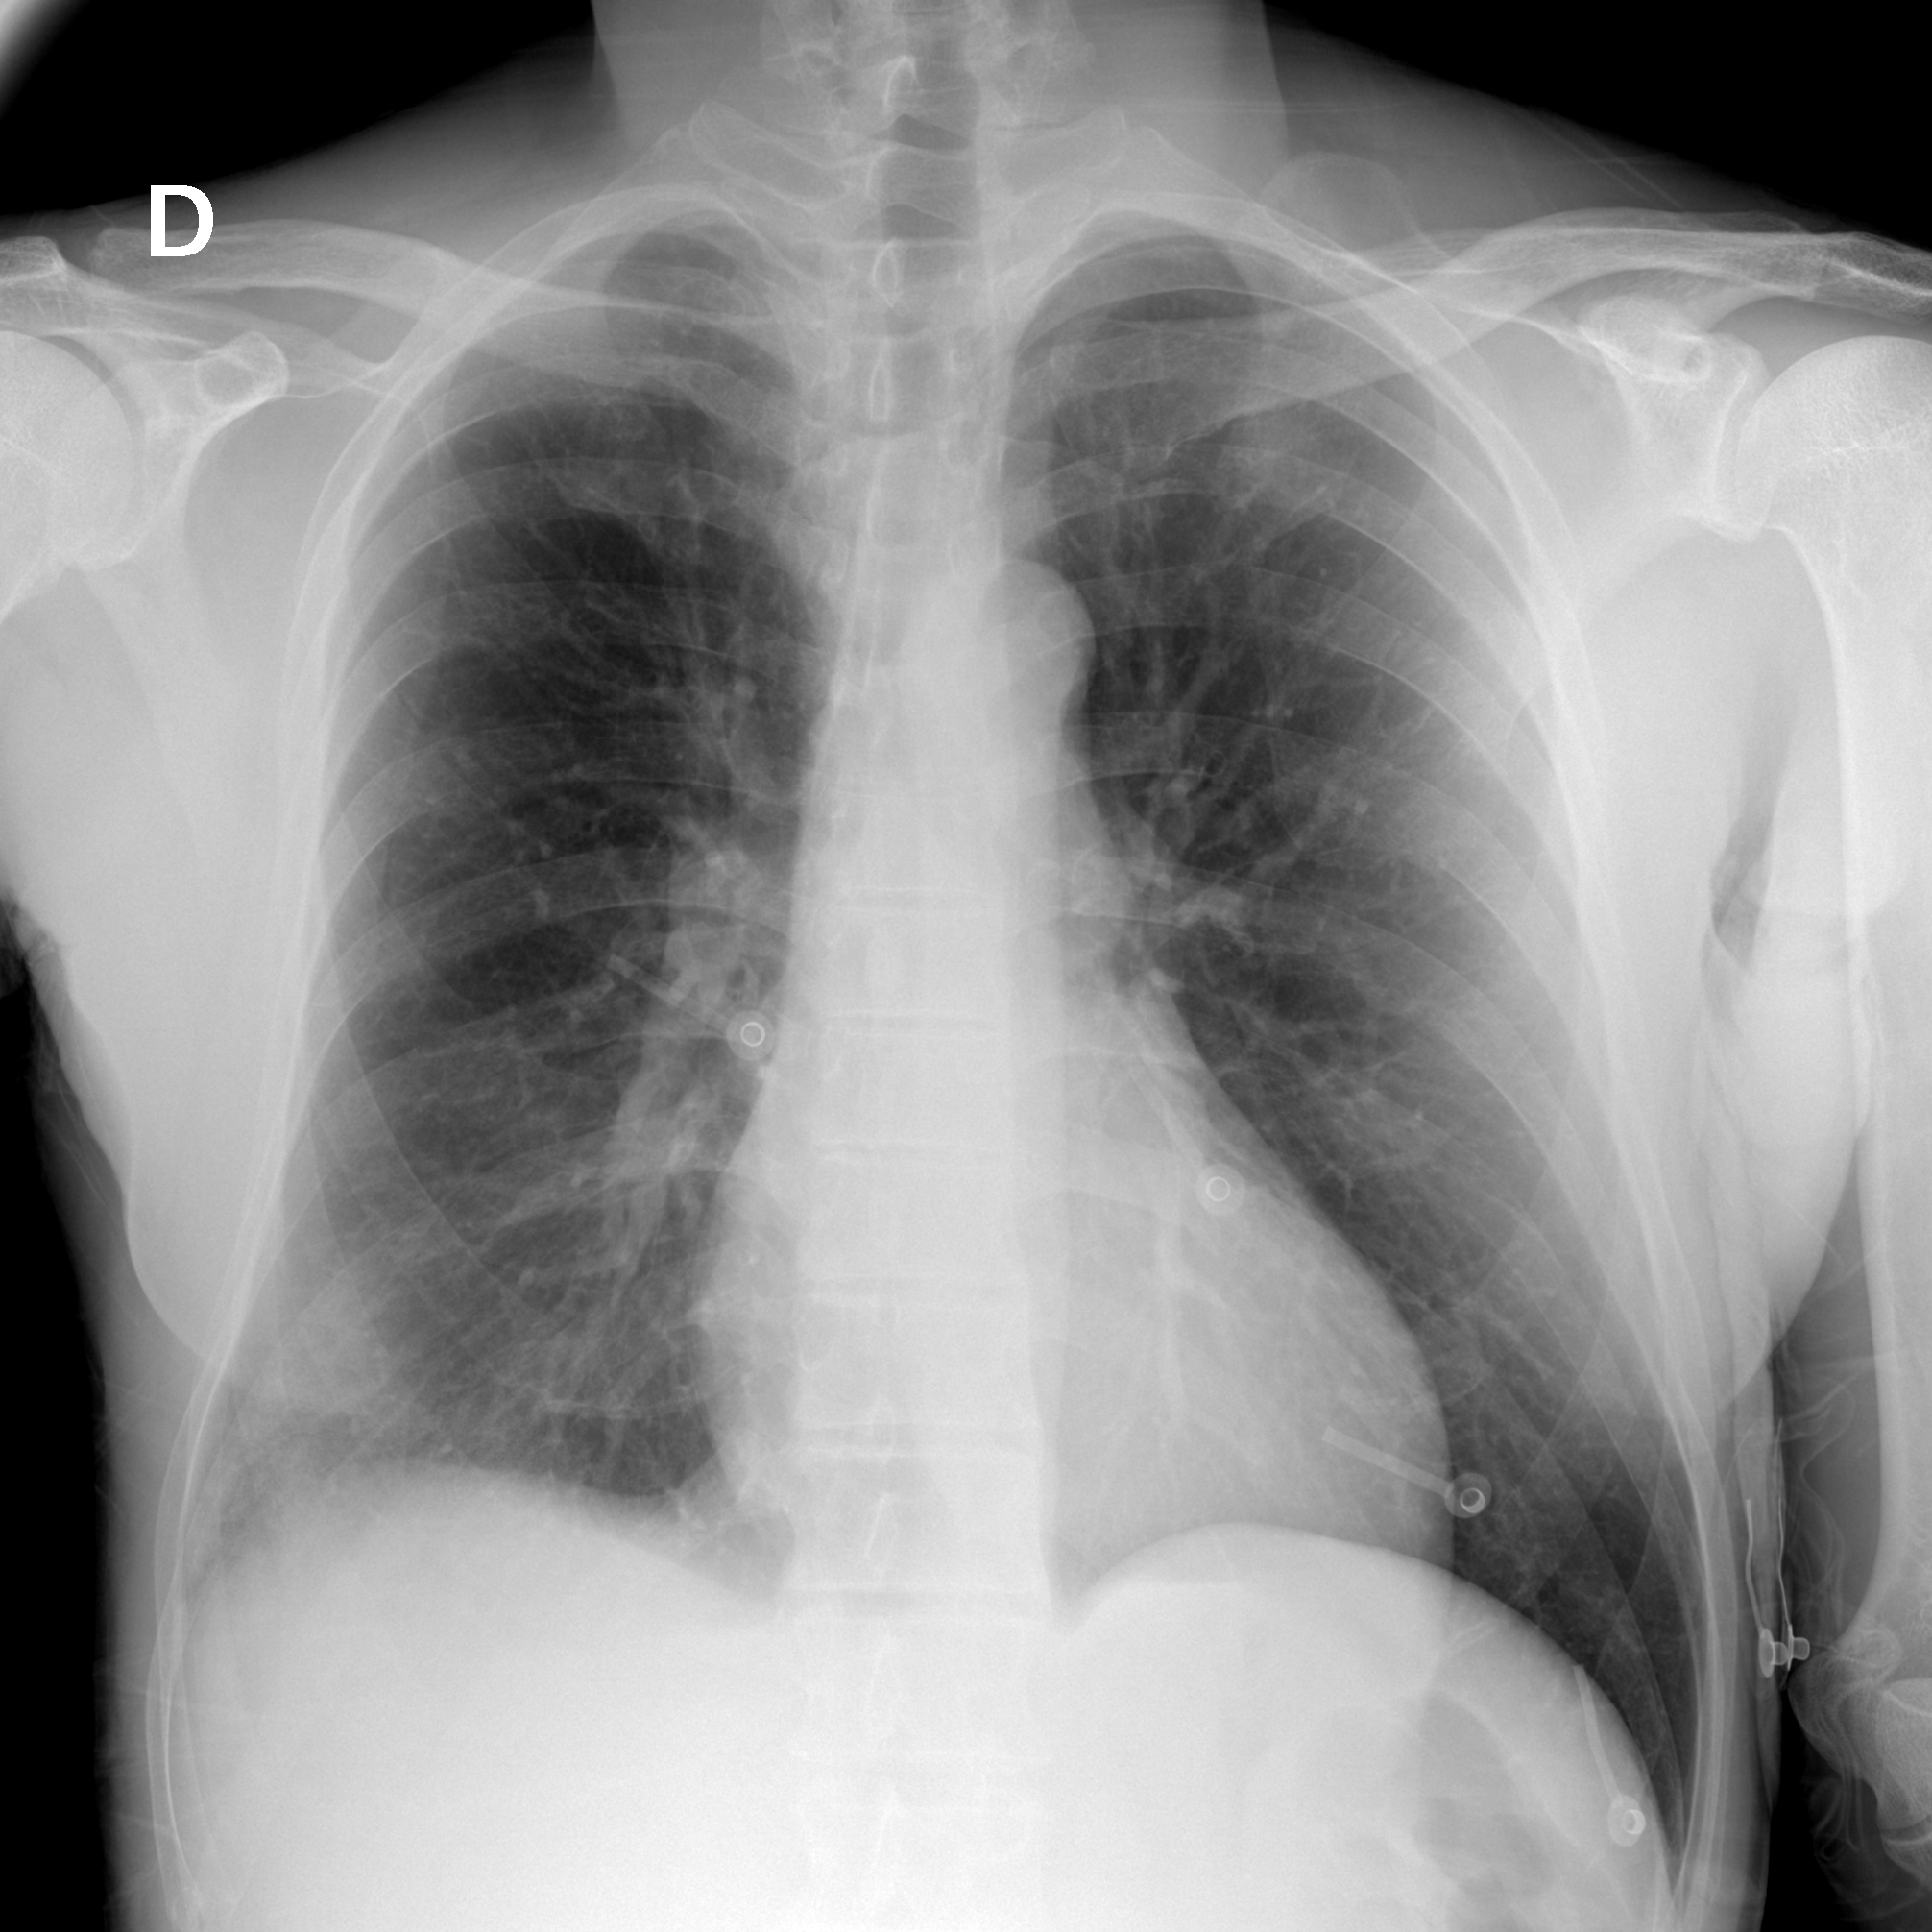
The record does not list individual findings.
Radiograph of the thorax, AP (anteroposterior) projection.
SARS-CoV-2 swab:
Positive (virus detected).